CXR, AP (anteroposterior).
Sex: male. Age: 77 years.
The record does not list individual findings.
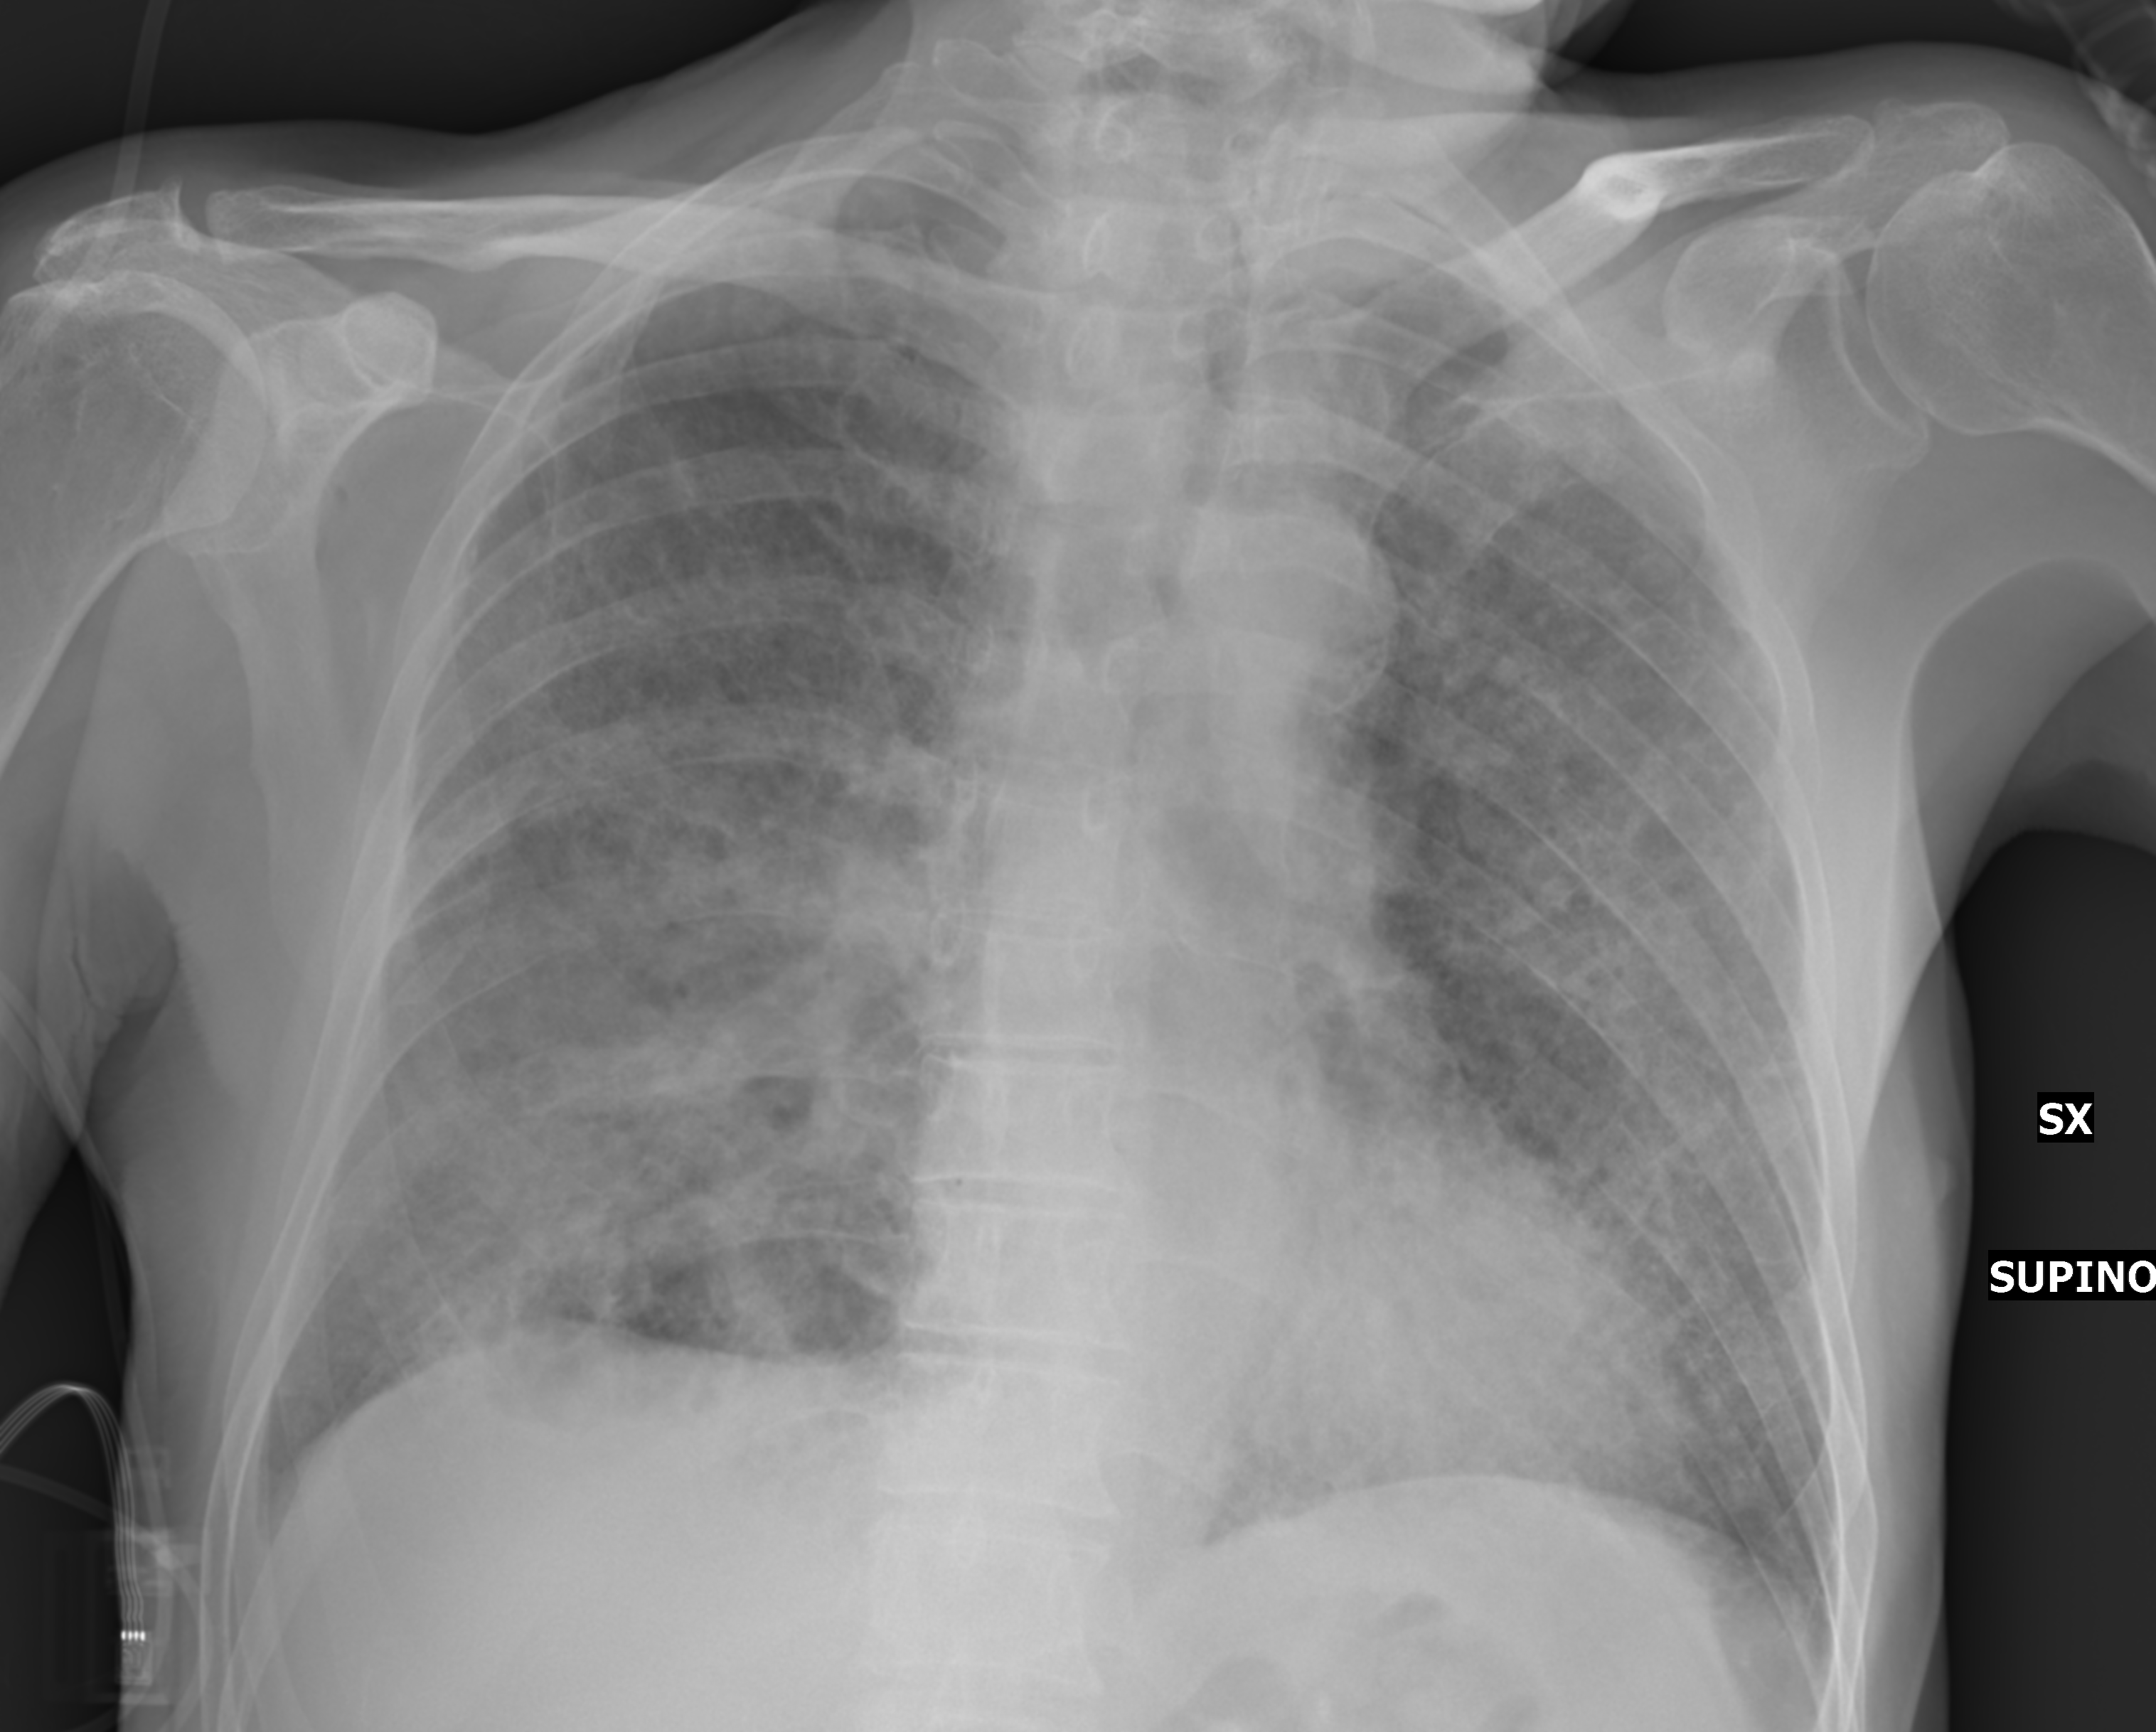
SARS-CoV-2 swab:
Positive.